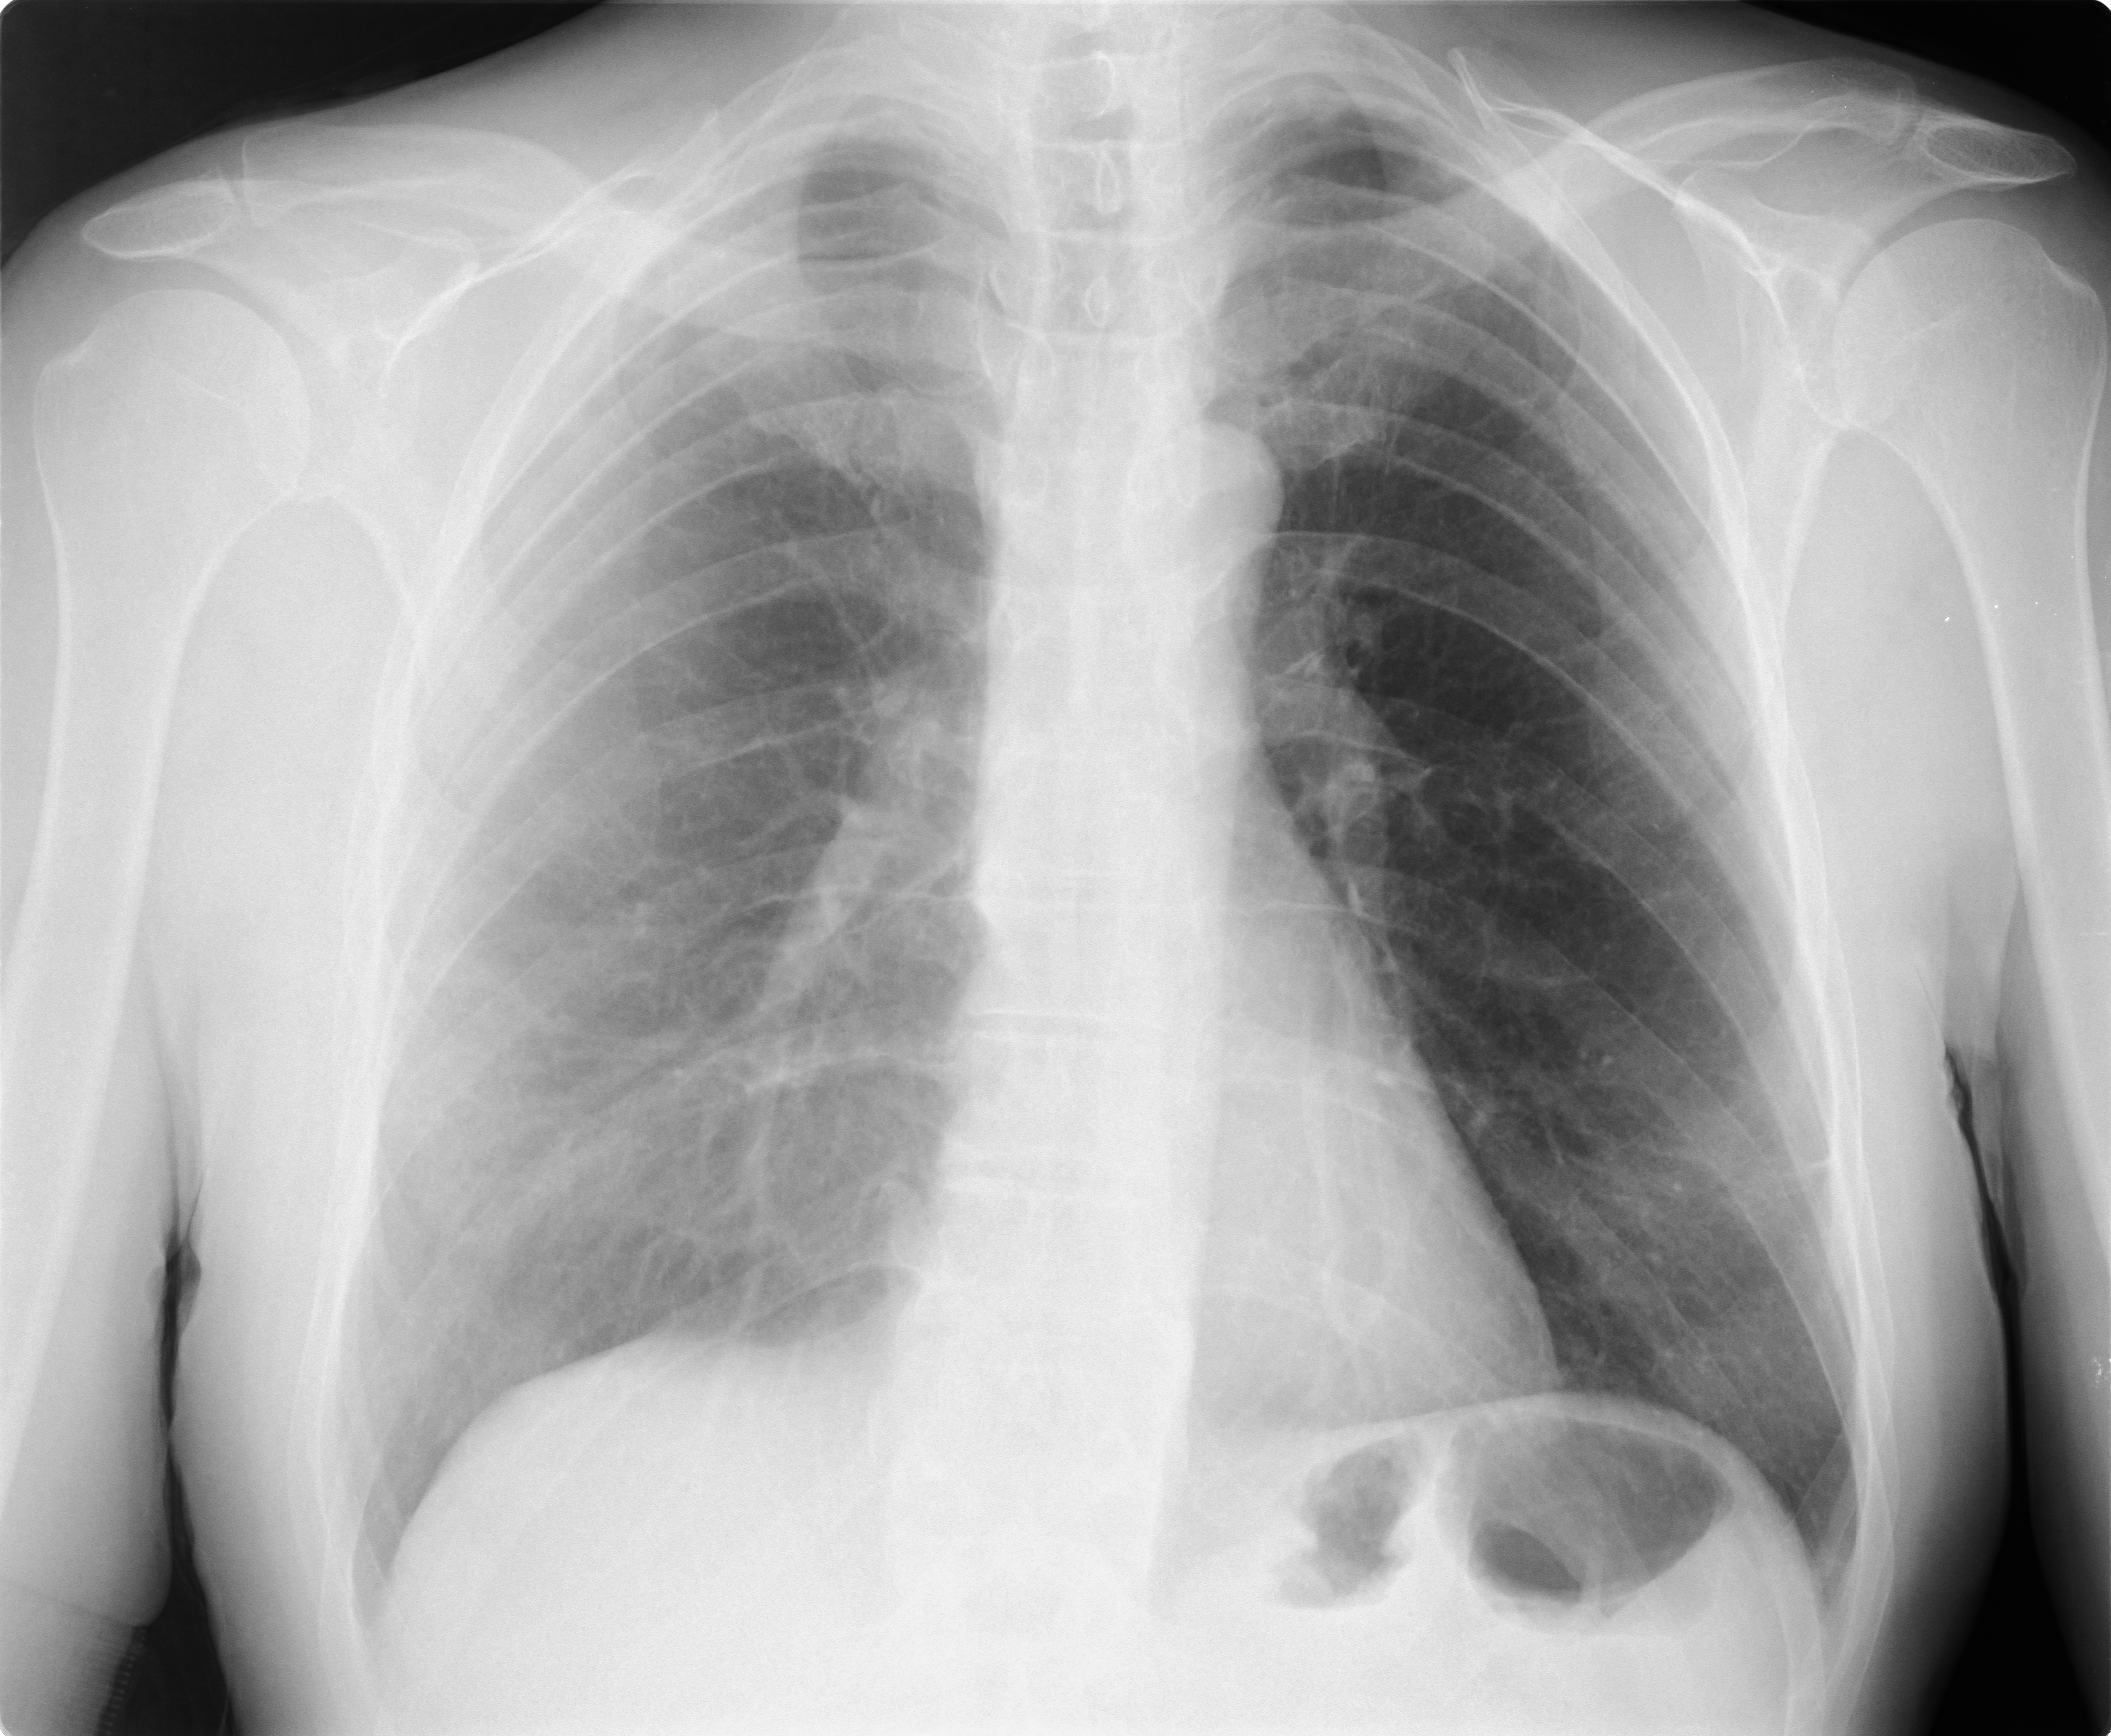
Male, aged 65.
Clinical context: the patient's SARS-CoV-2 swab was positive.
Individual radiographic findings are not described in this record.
Chest X-ray.
Radiologists classed the examination as showing a radiological finding.